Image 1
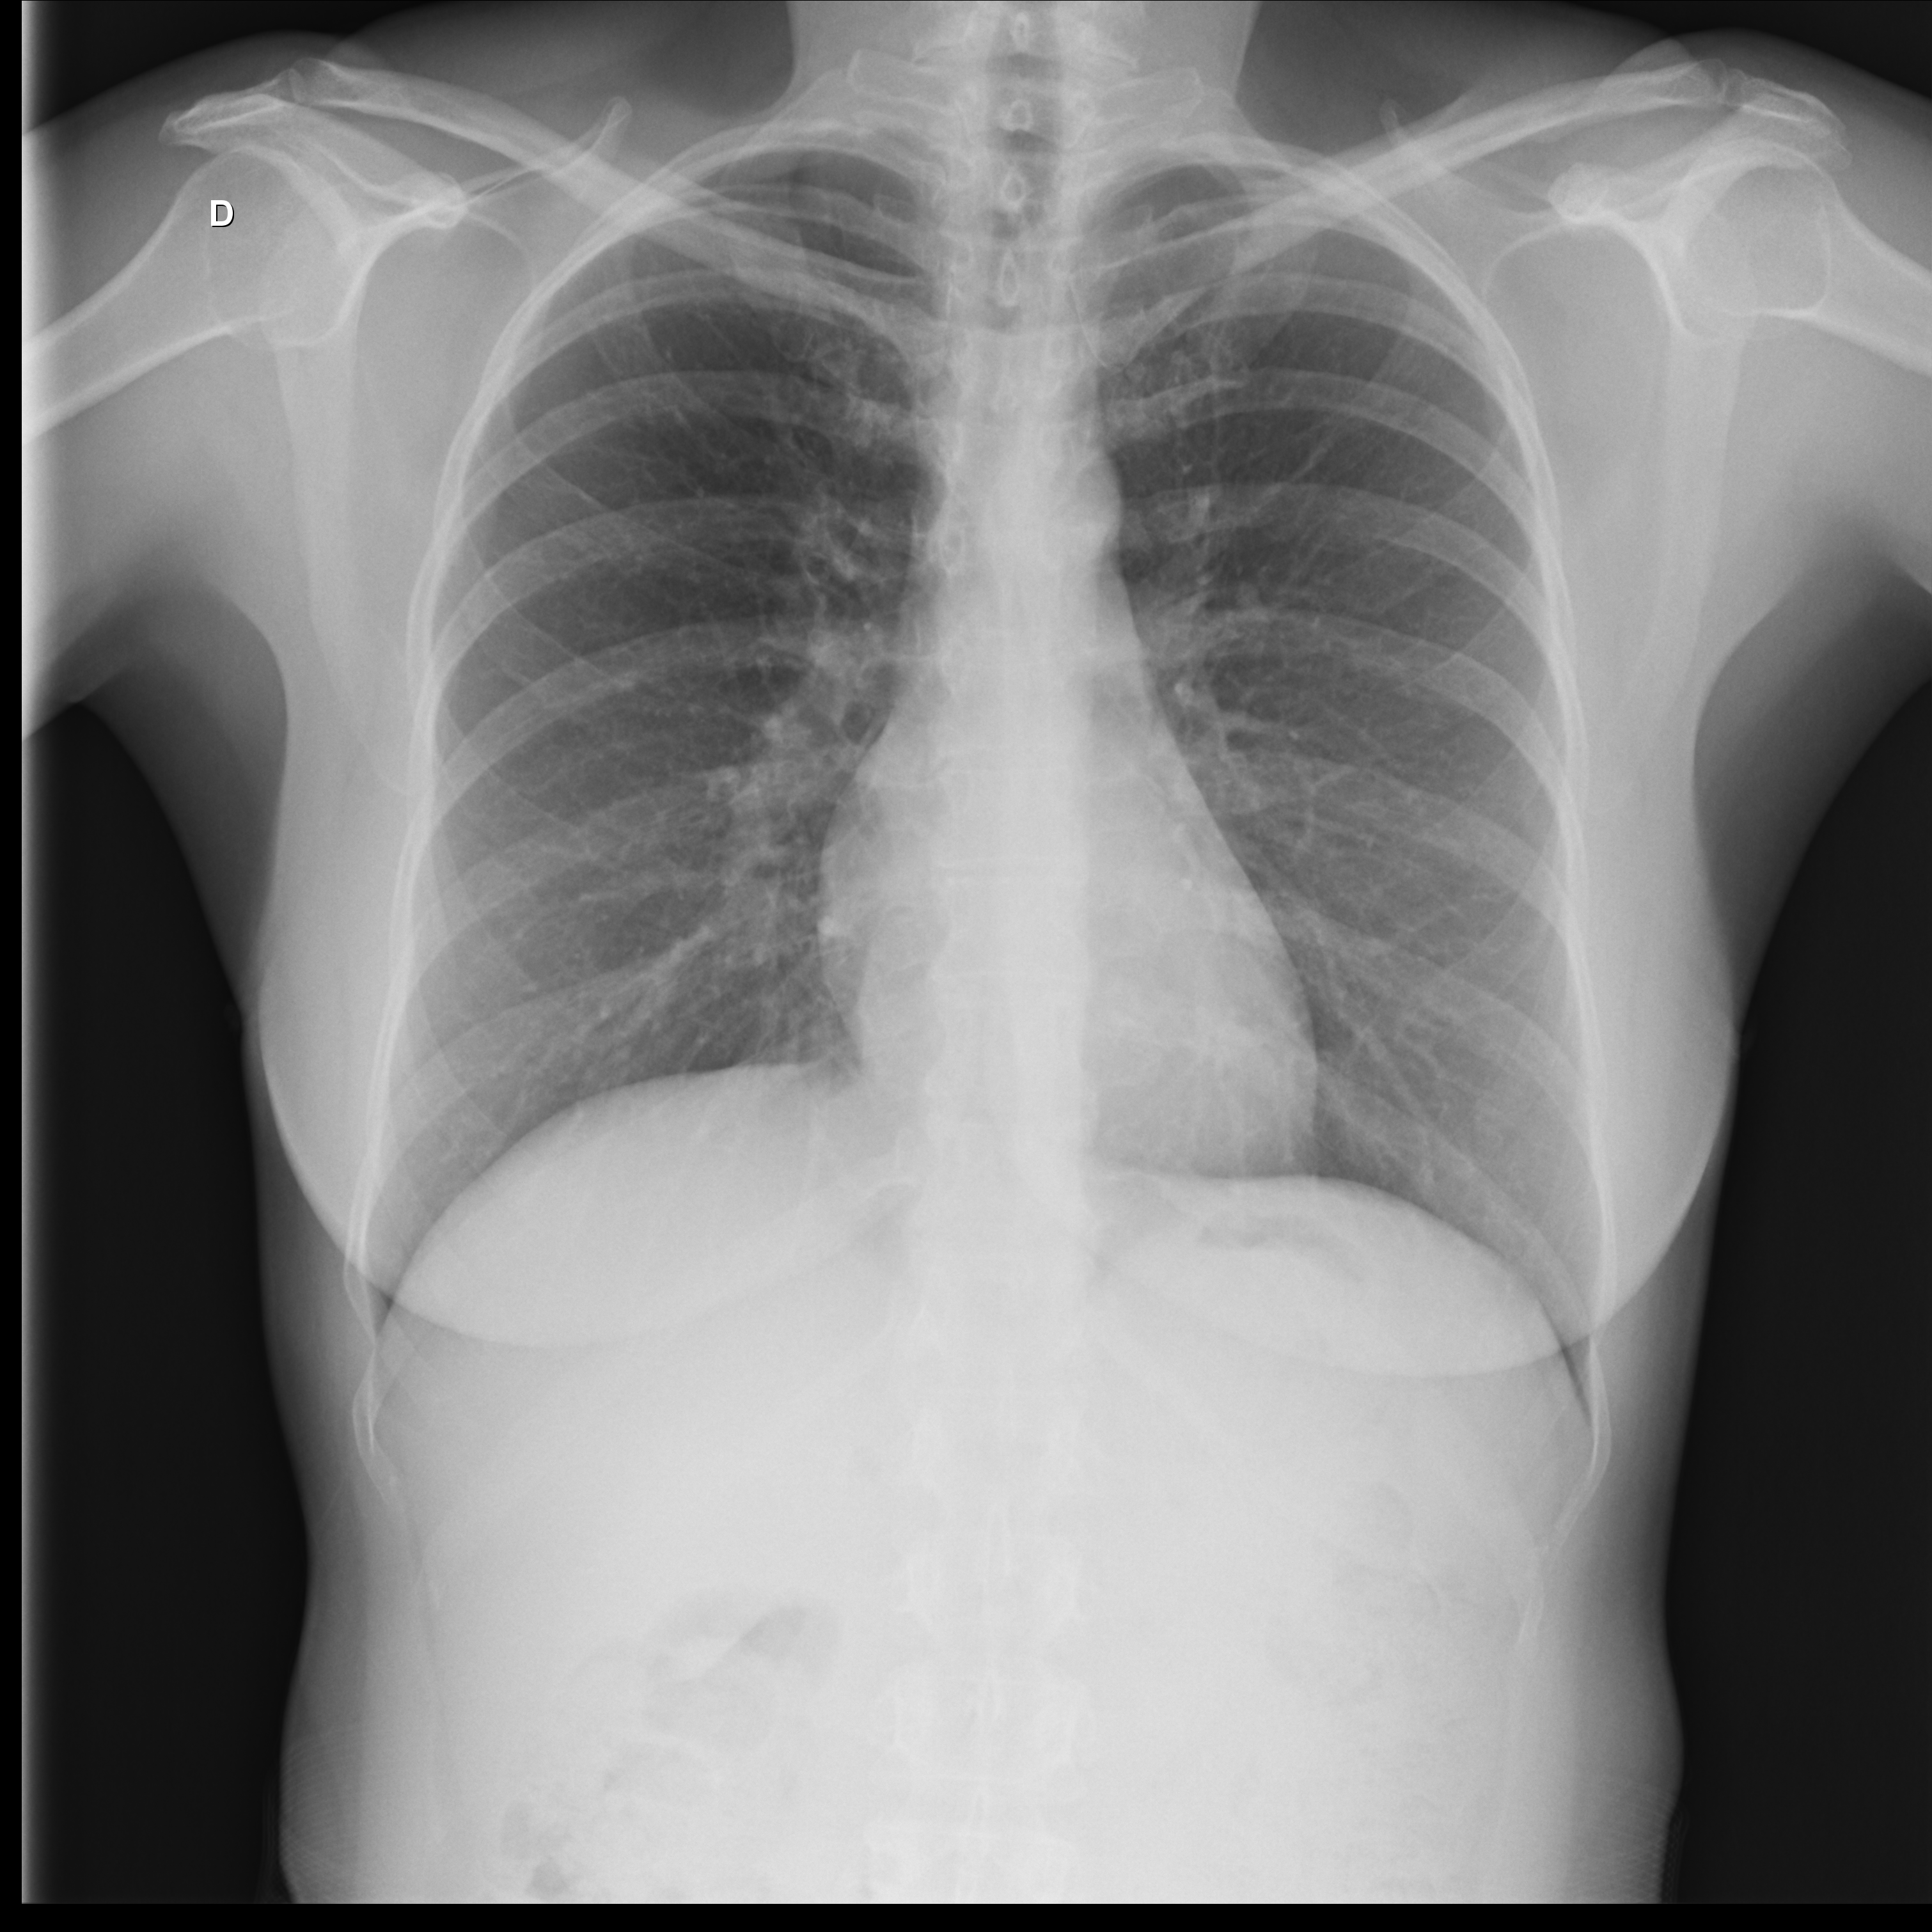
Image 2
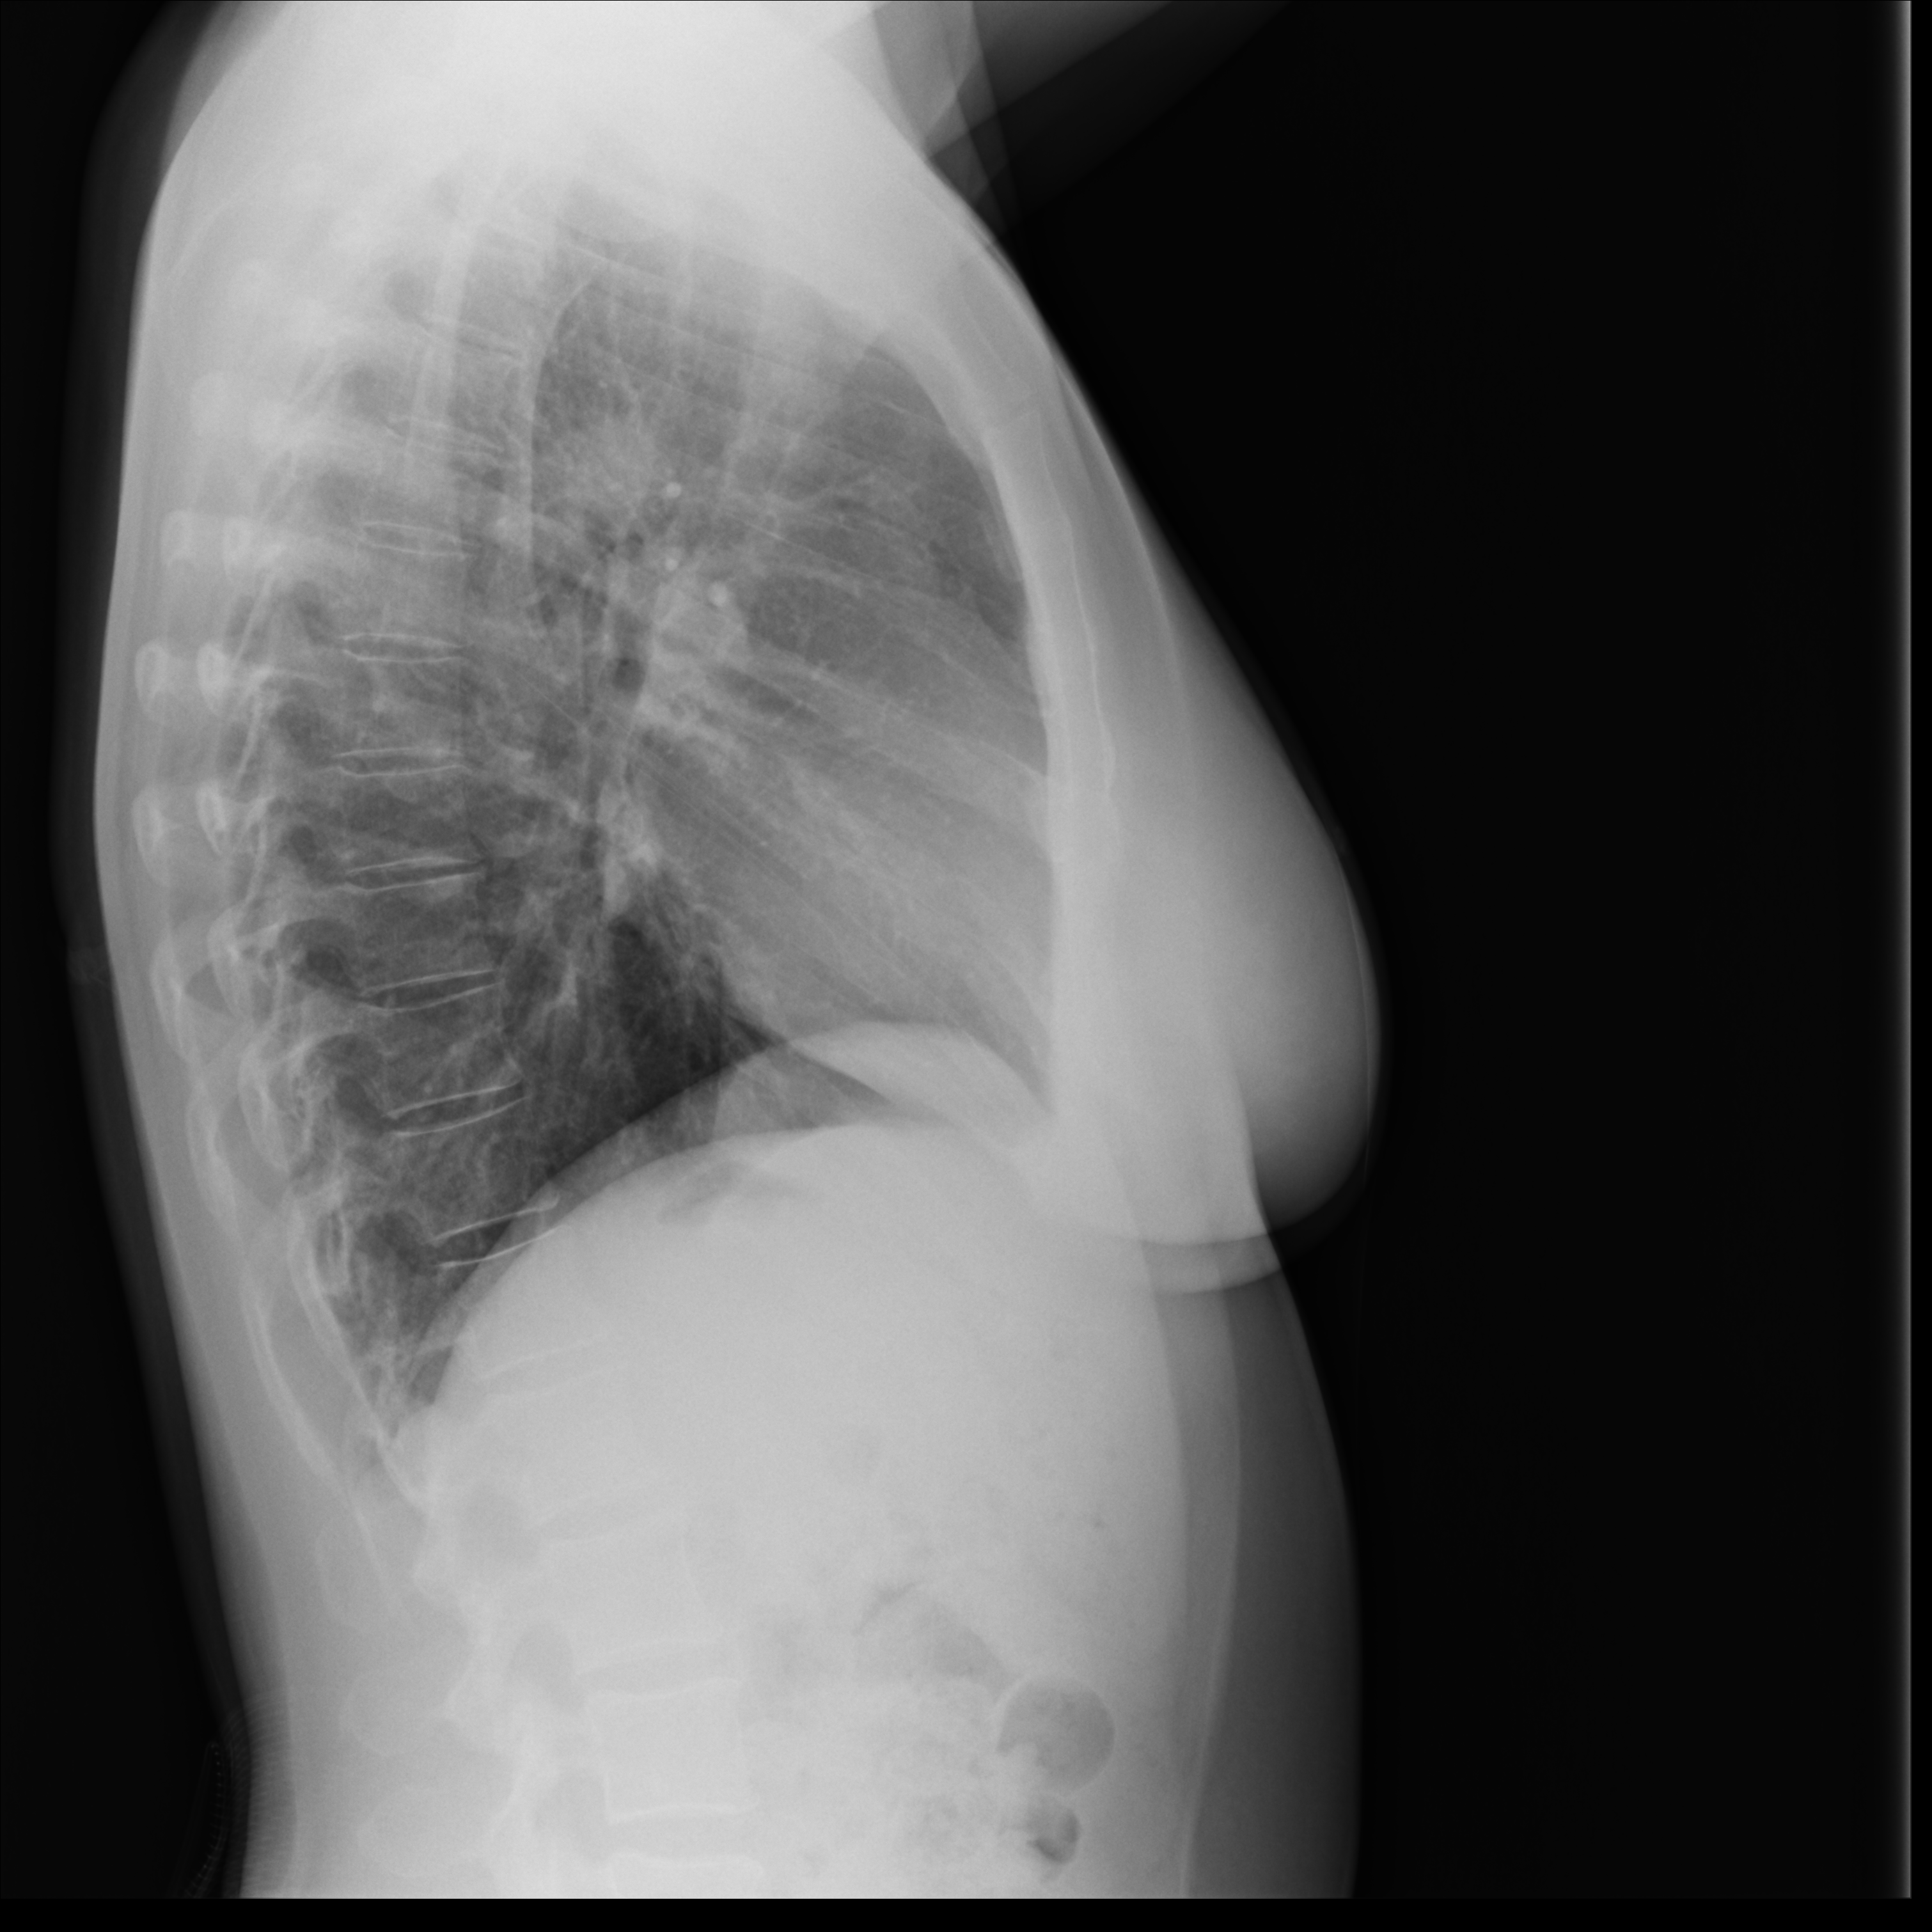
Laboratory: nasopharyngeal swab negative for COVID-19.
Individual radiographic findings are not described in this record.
{"study": "chest X-ray", "view": "PA (Image 1), lateral (Image 2)", "finding_label": "no apparent lung abnormality"}